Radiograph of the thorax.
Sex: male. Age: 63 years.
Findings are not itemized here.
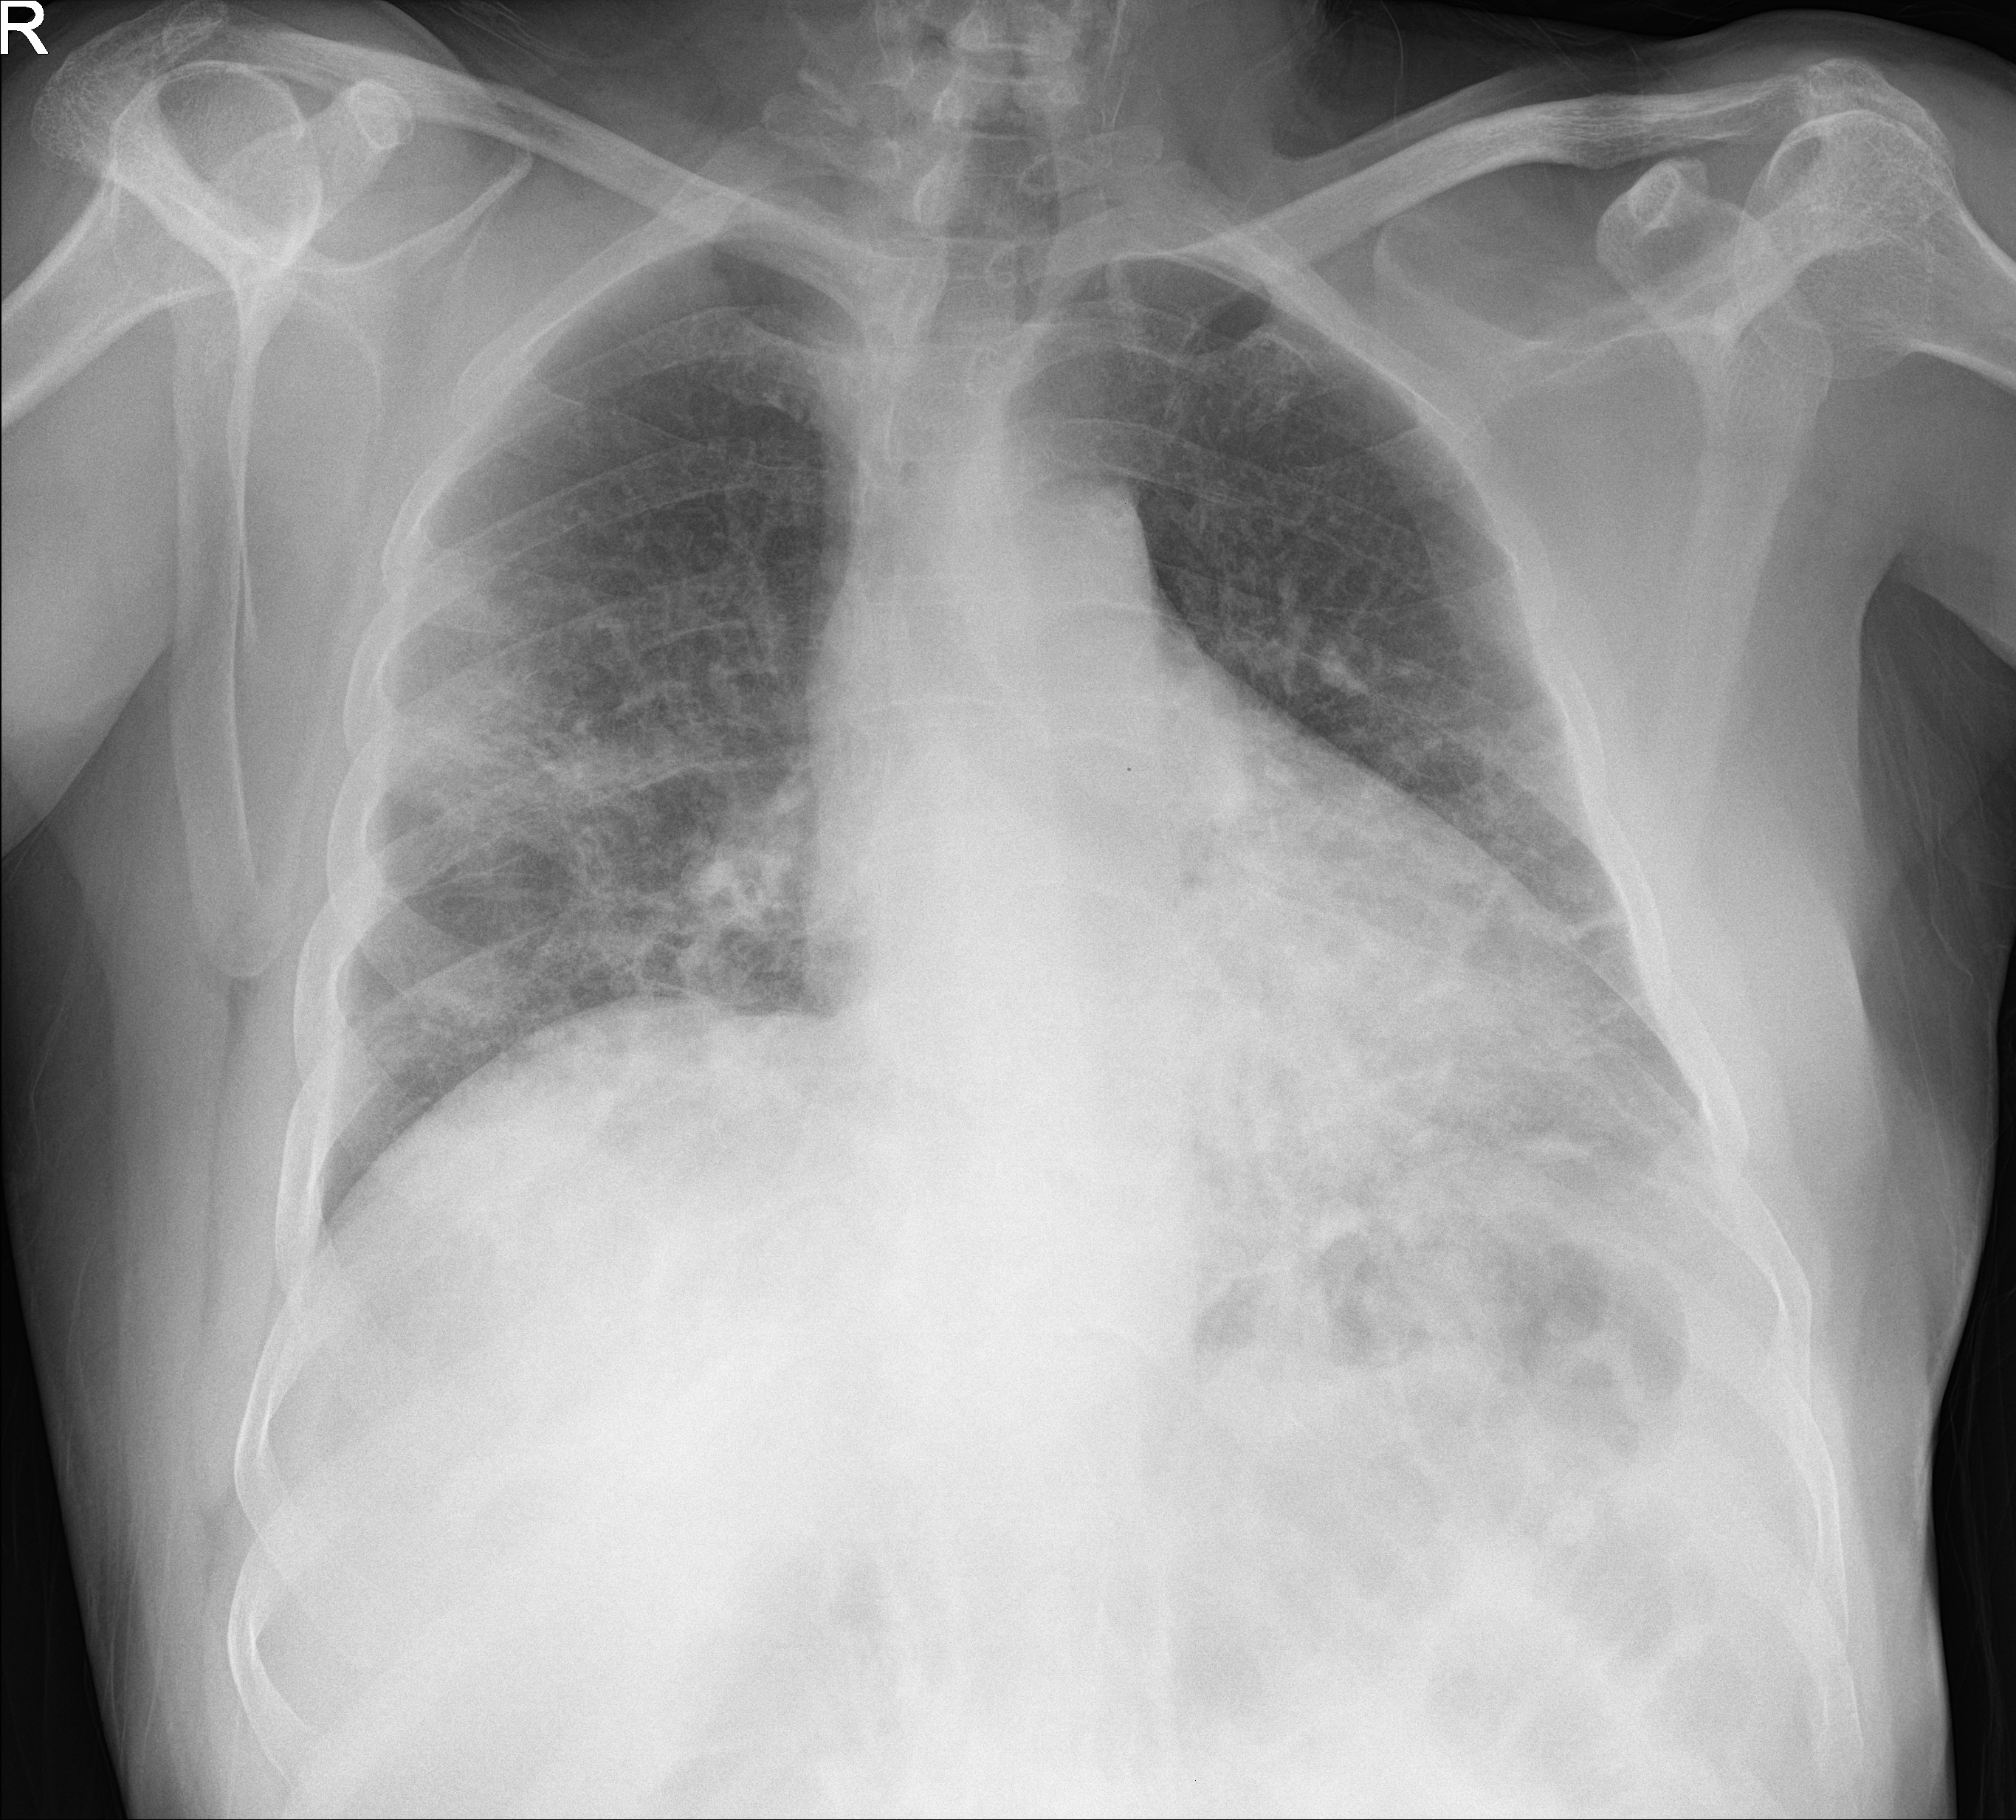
The patient tested positive for COVID-19 on a nasopharyngeal swab.